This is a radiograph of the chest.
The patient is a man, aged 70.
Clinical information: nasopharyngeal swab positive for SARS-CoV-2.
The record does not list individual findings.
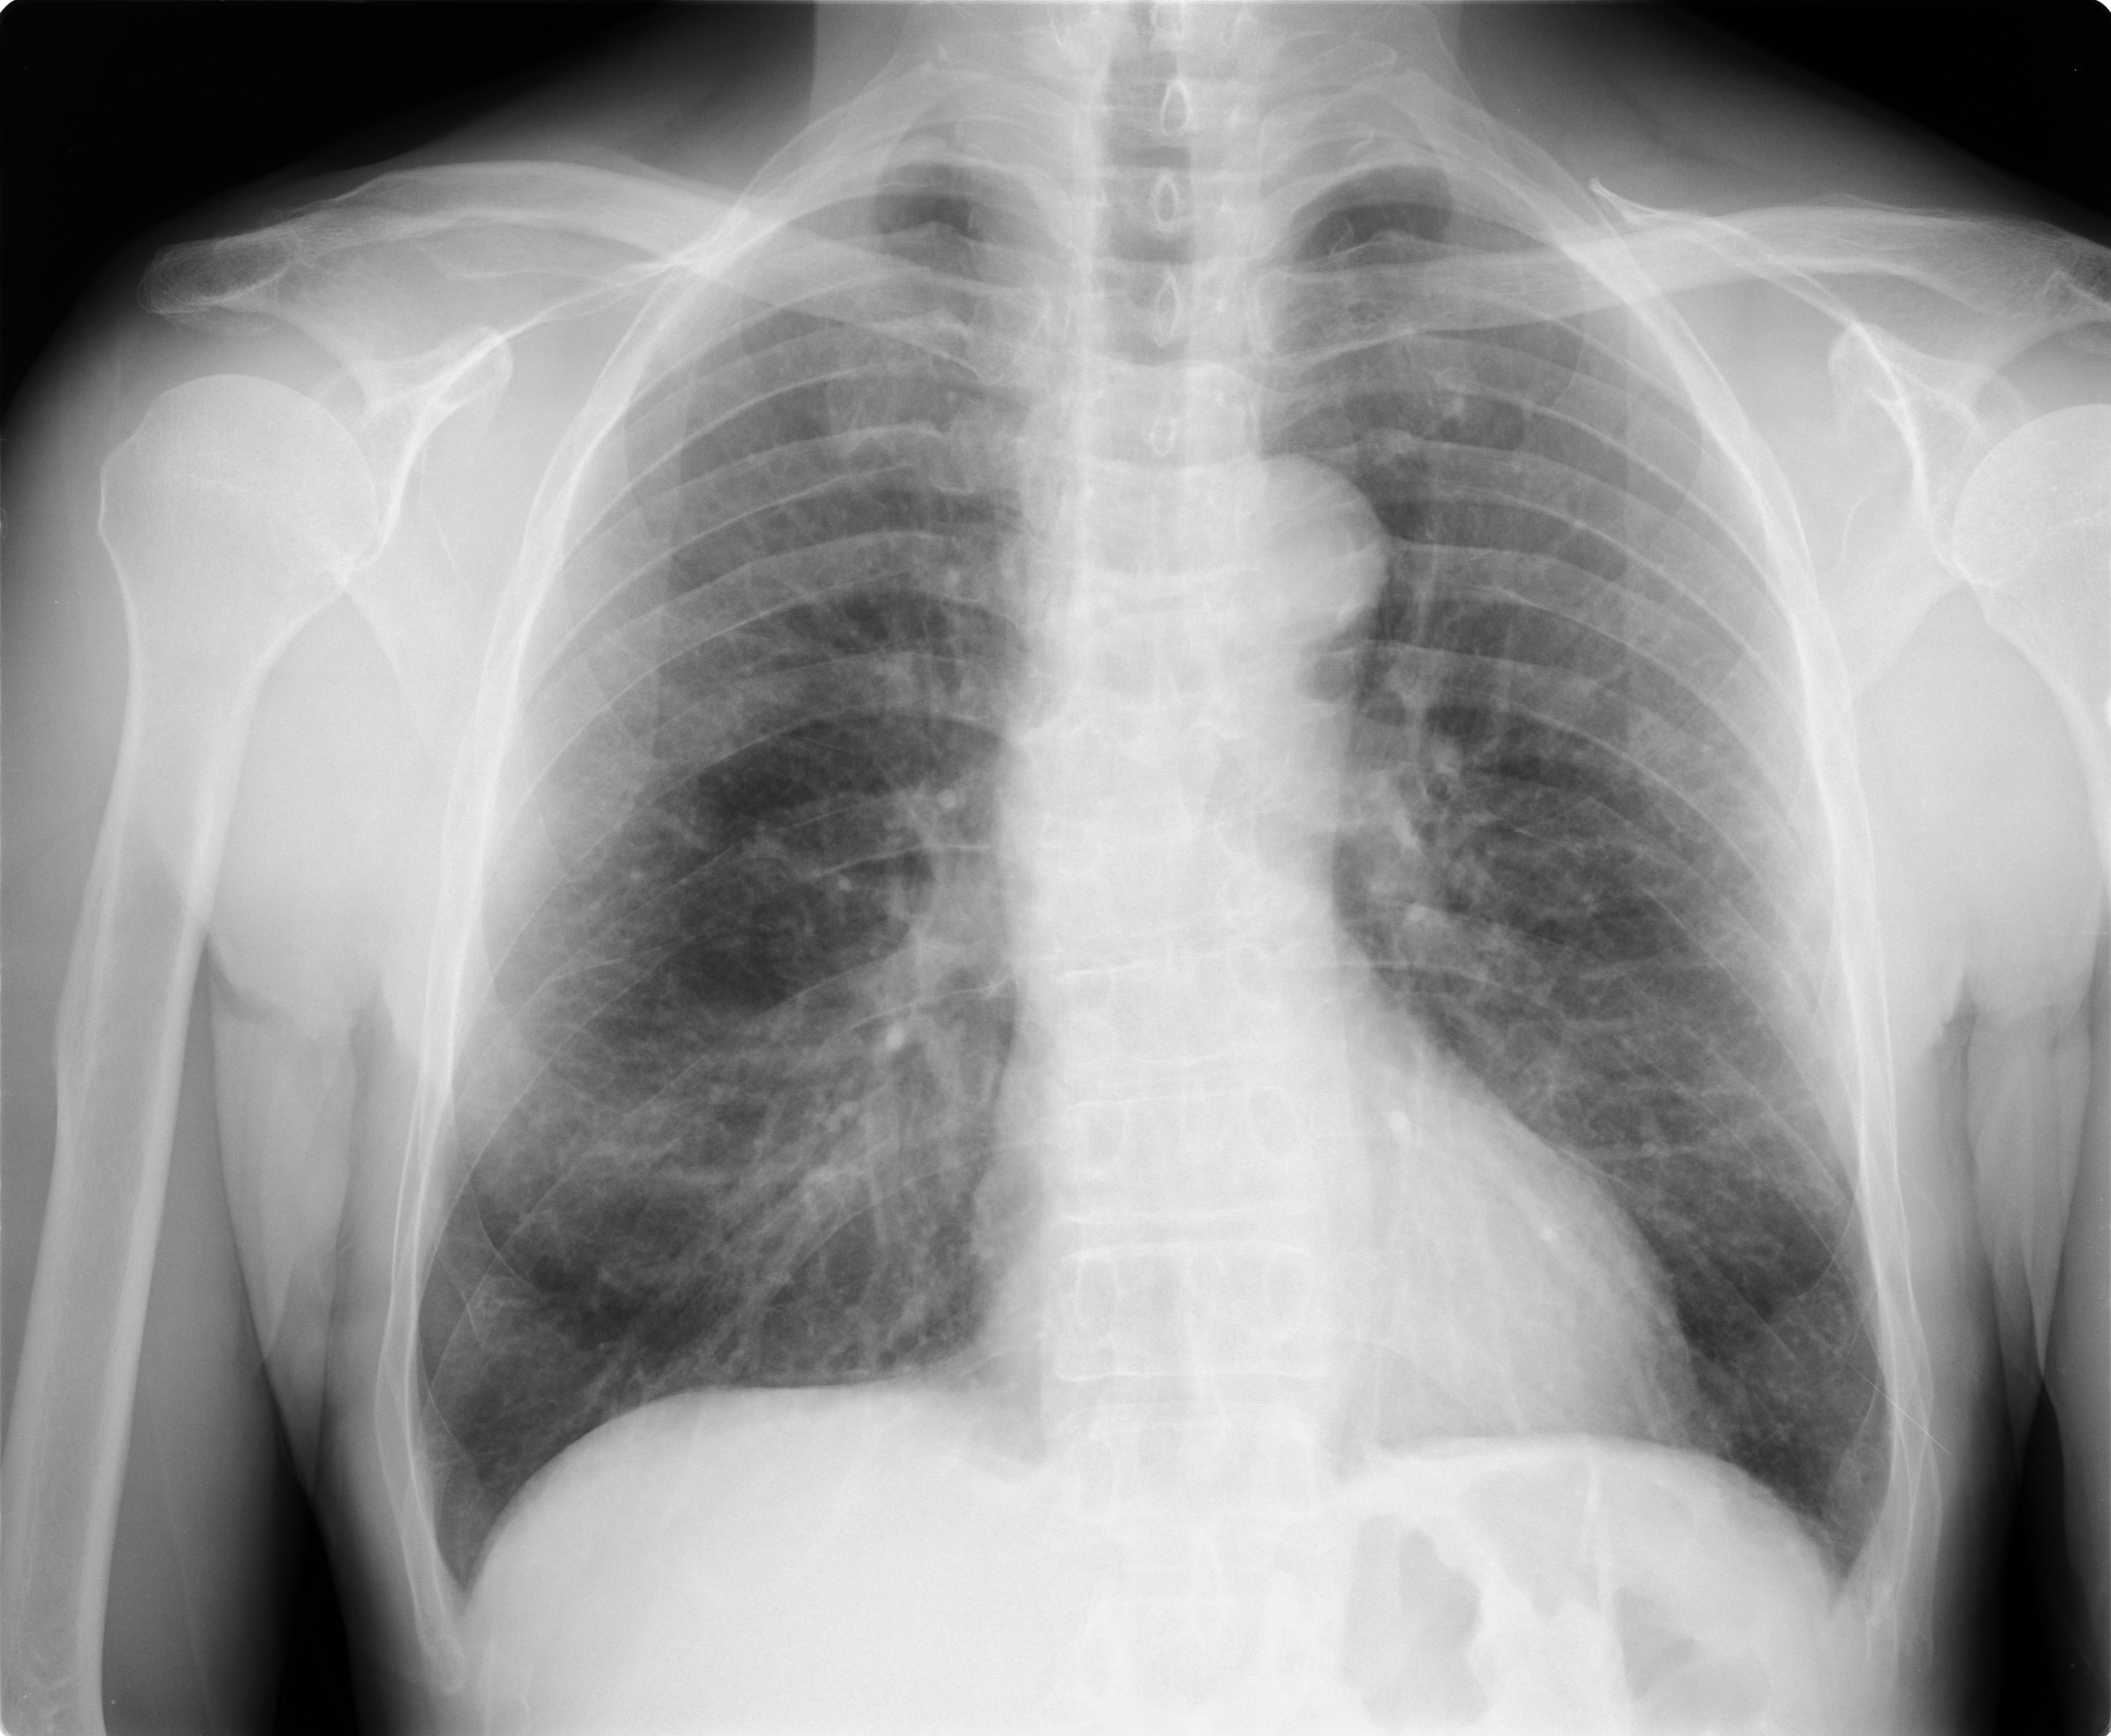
The examination was labelled abnormal by radiologists.